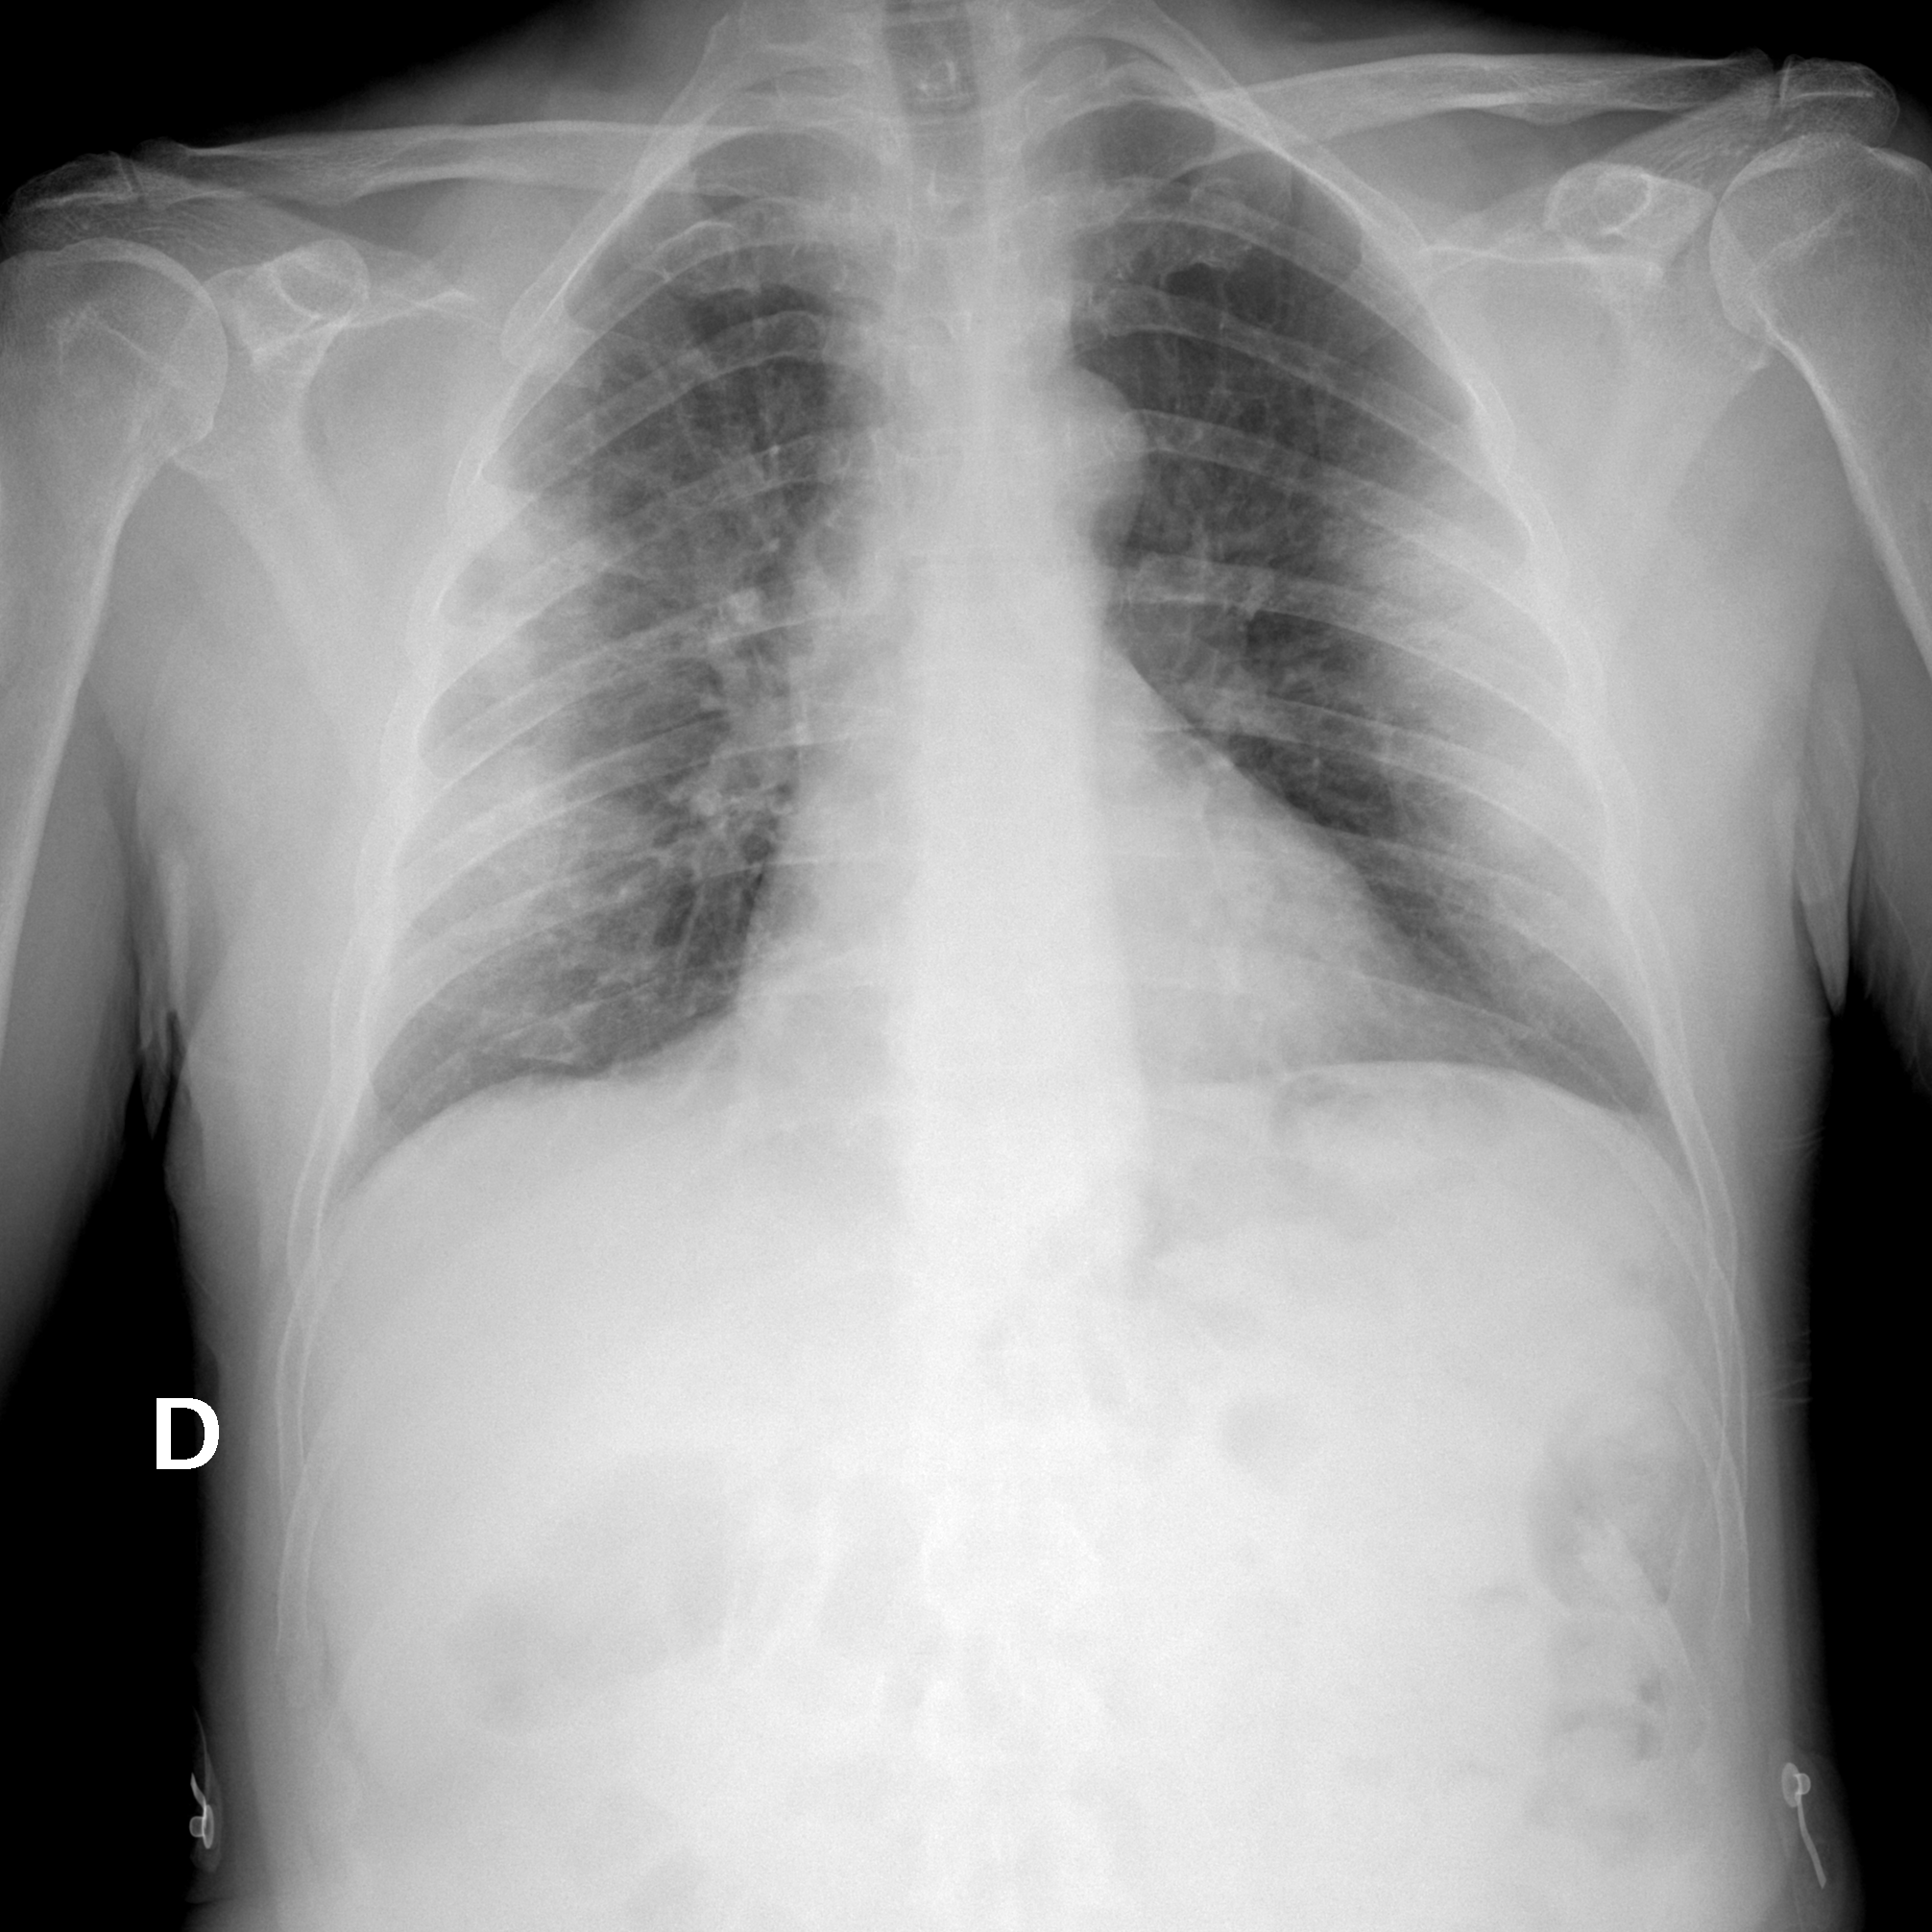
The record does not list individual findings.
CXR, anteroposterior (AP).
The nasopharyngeal swab was positive for SARS-CoV-2.